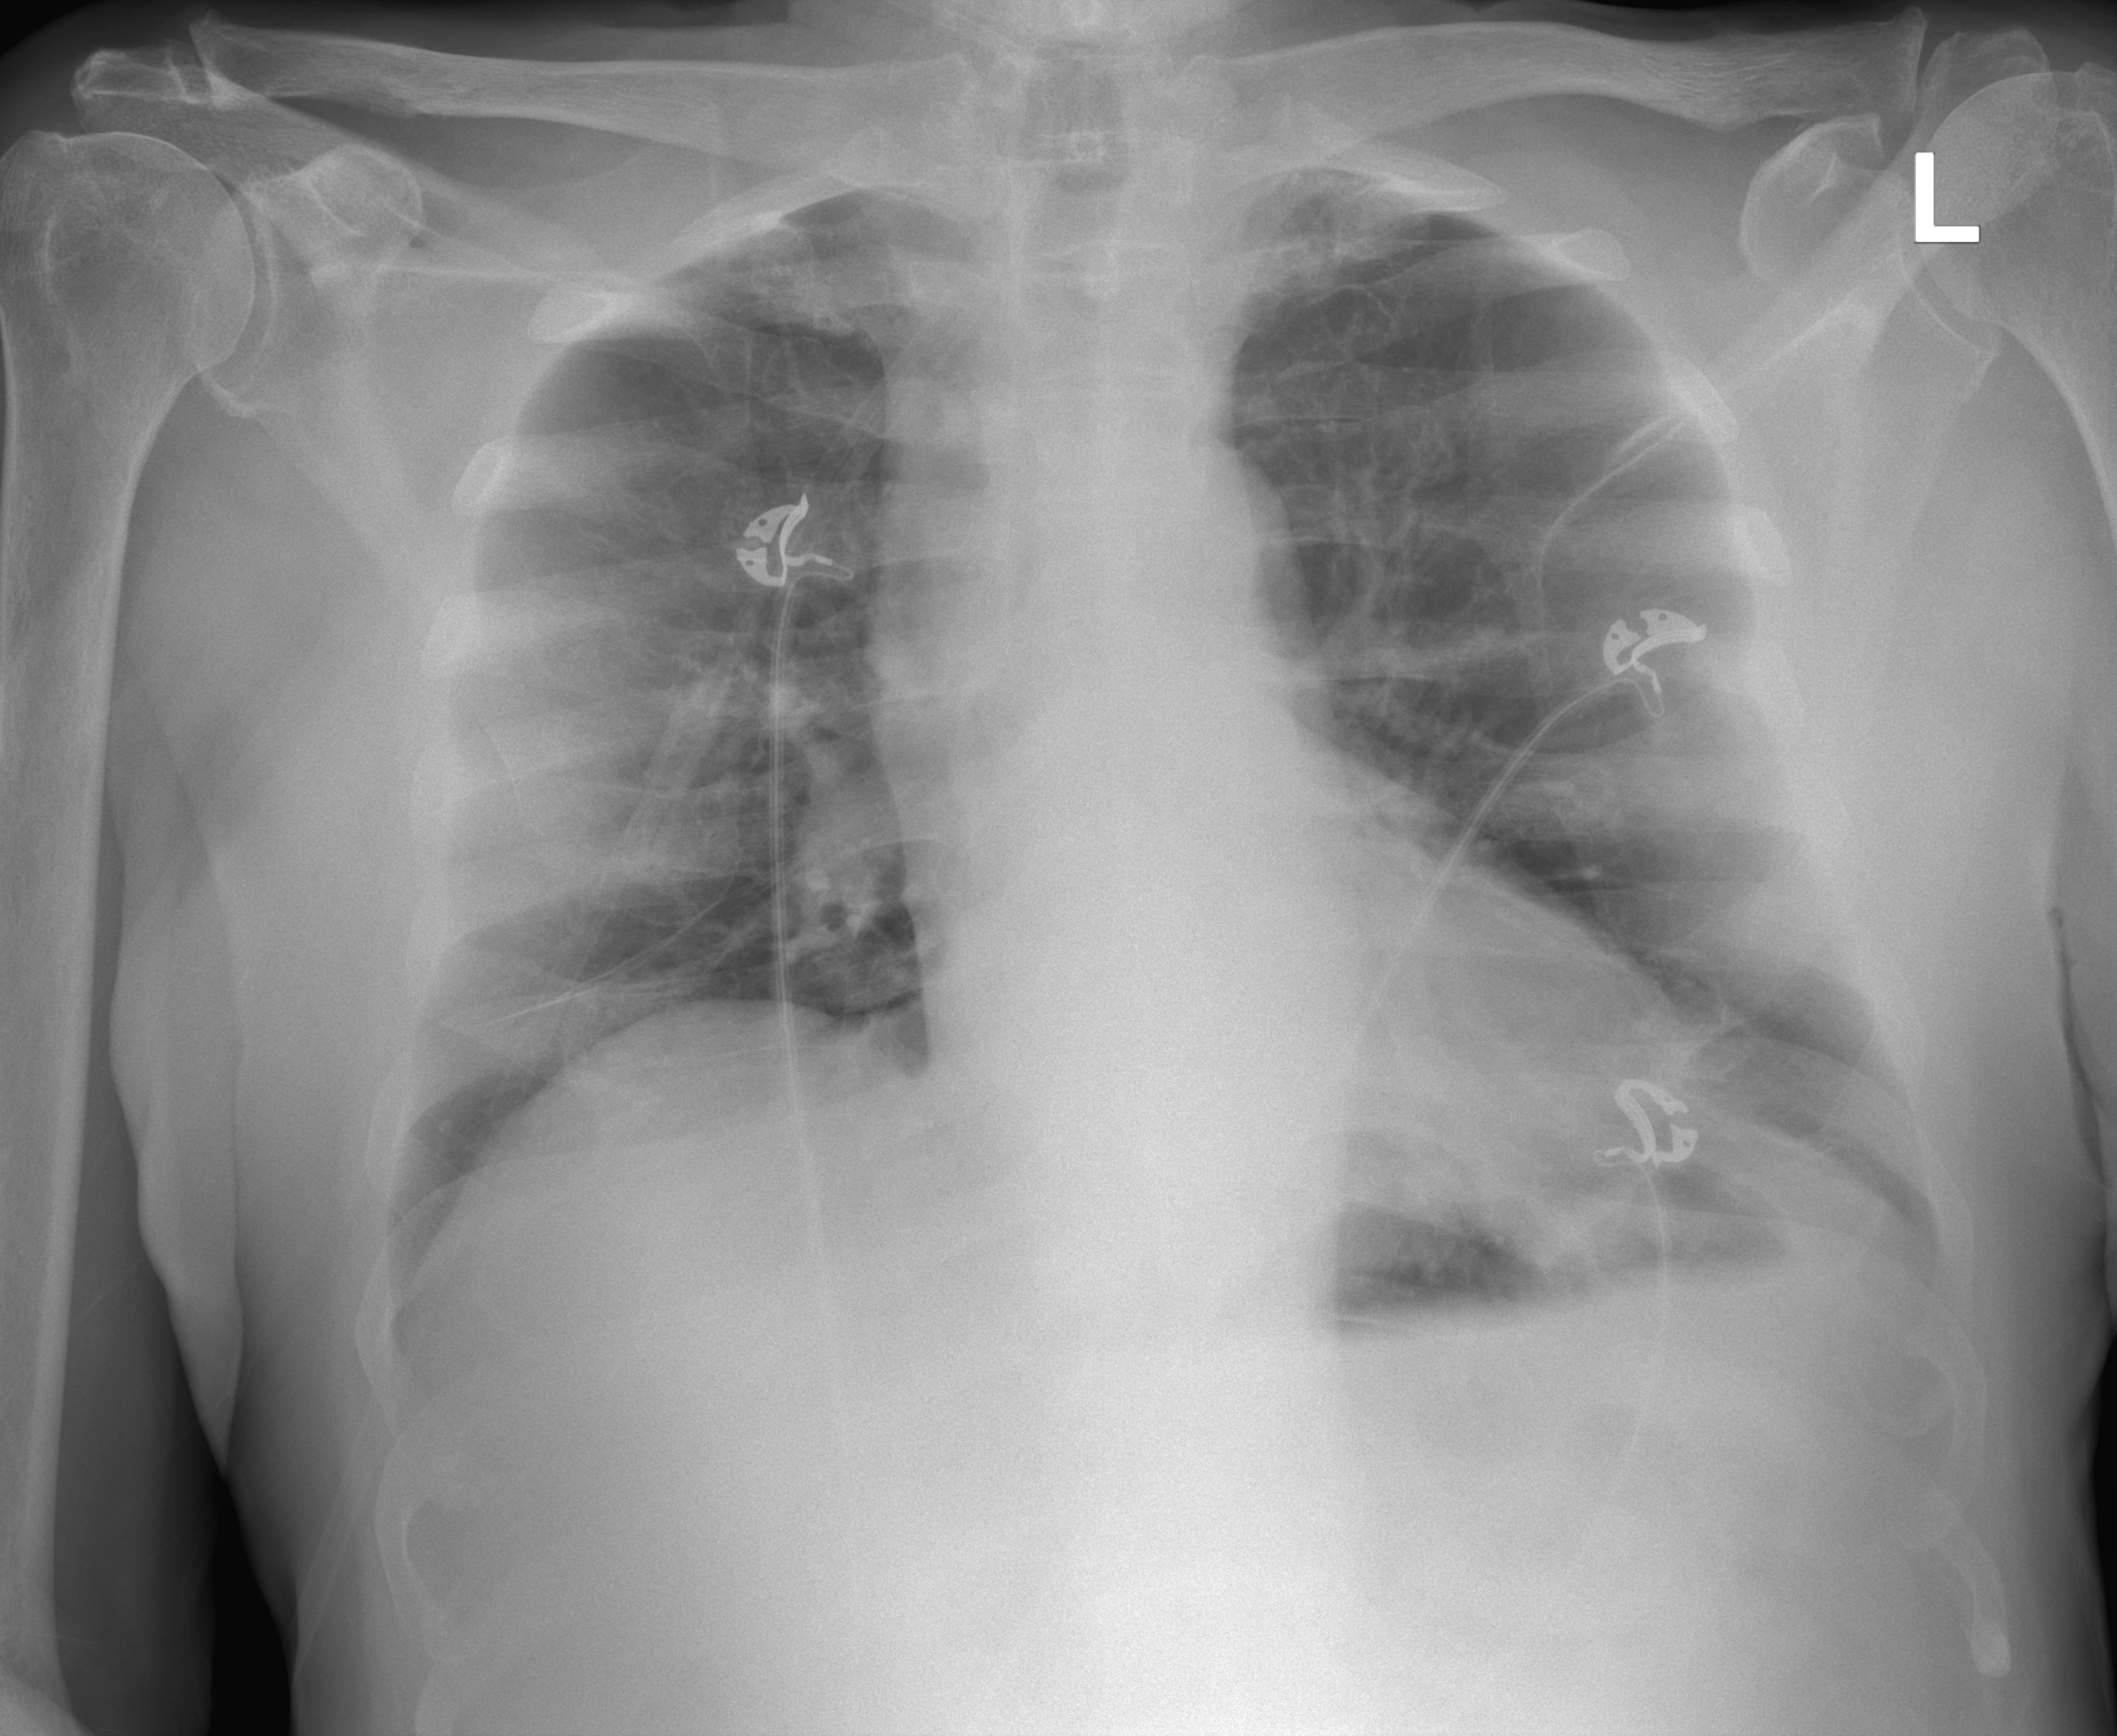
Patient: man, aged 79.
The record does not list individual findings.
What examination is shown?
This is a chest radiograph in the AP (anteroposterior) projection.
Laboratory testing of a nasopharyngeal swab was positive for SARS-CoV-2.